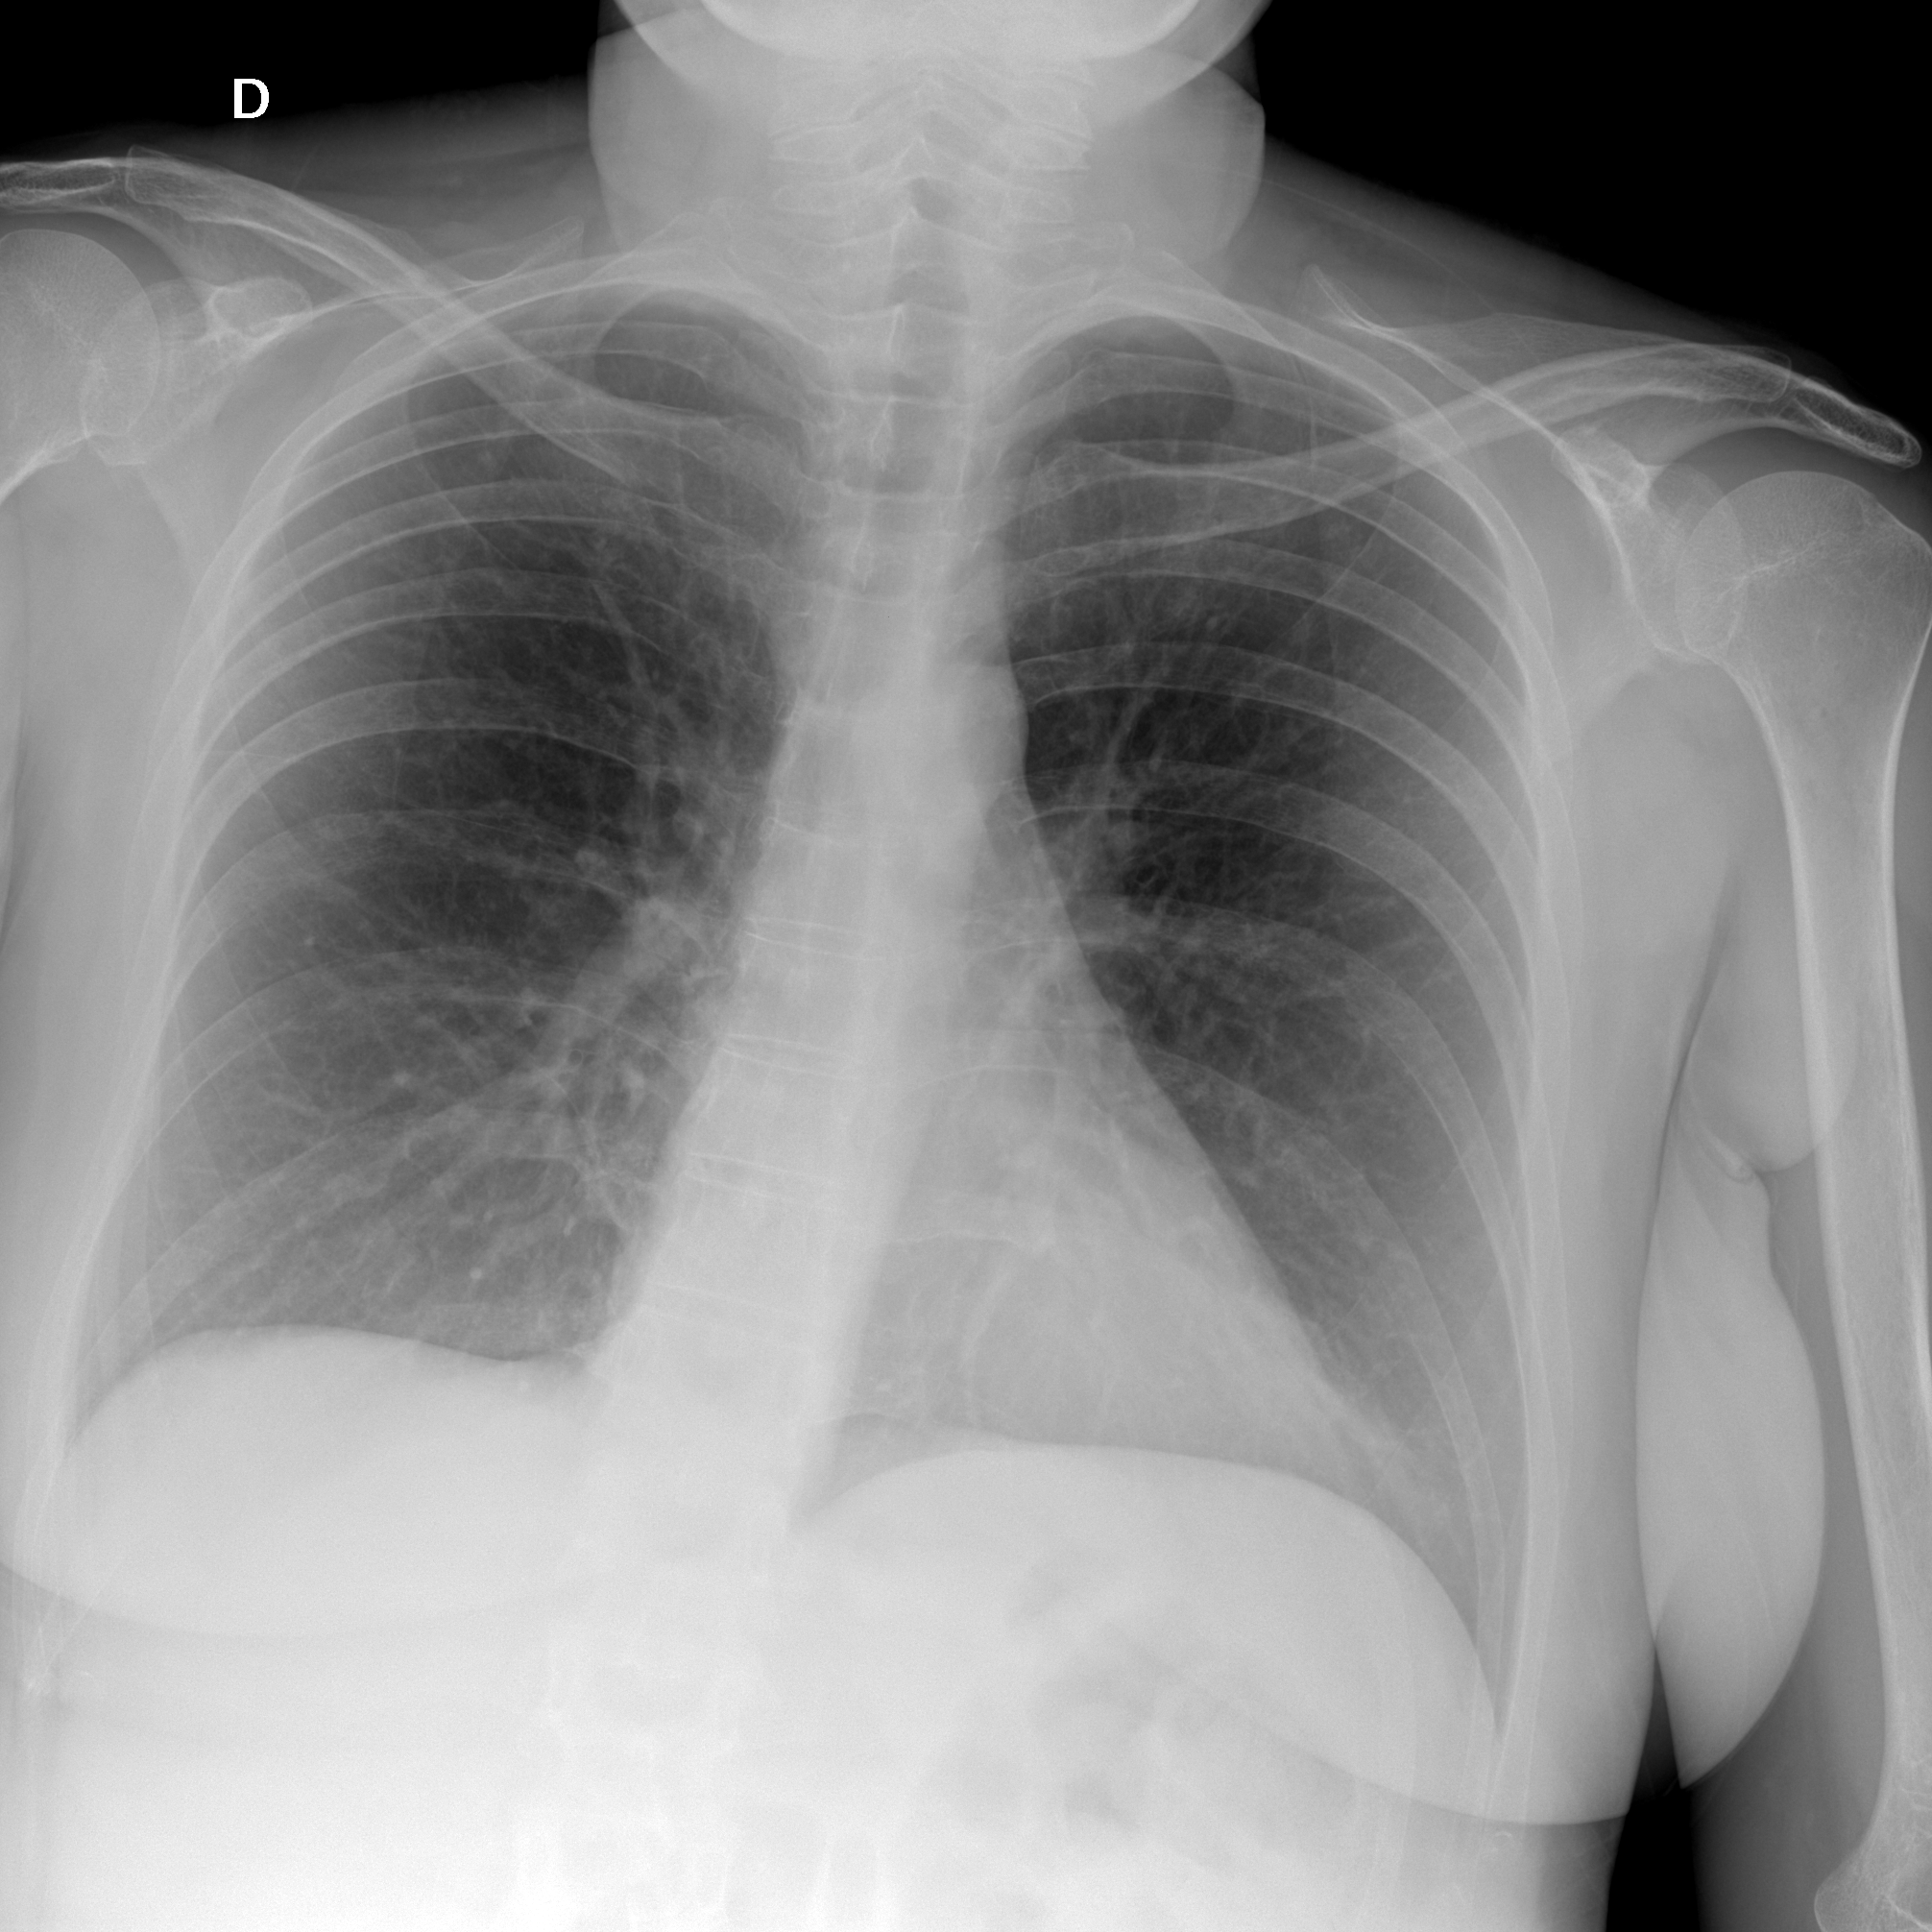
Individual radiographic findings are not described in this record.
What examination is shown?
Radiograph of the thorax, anteroposterior (AP) projection.
The patient's COVID-19 swab test came back negative.
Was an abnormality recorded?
Yes. A radiological abnormality was recorded.